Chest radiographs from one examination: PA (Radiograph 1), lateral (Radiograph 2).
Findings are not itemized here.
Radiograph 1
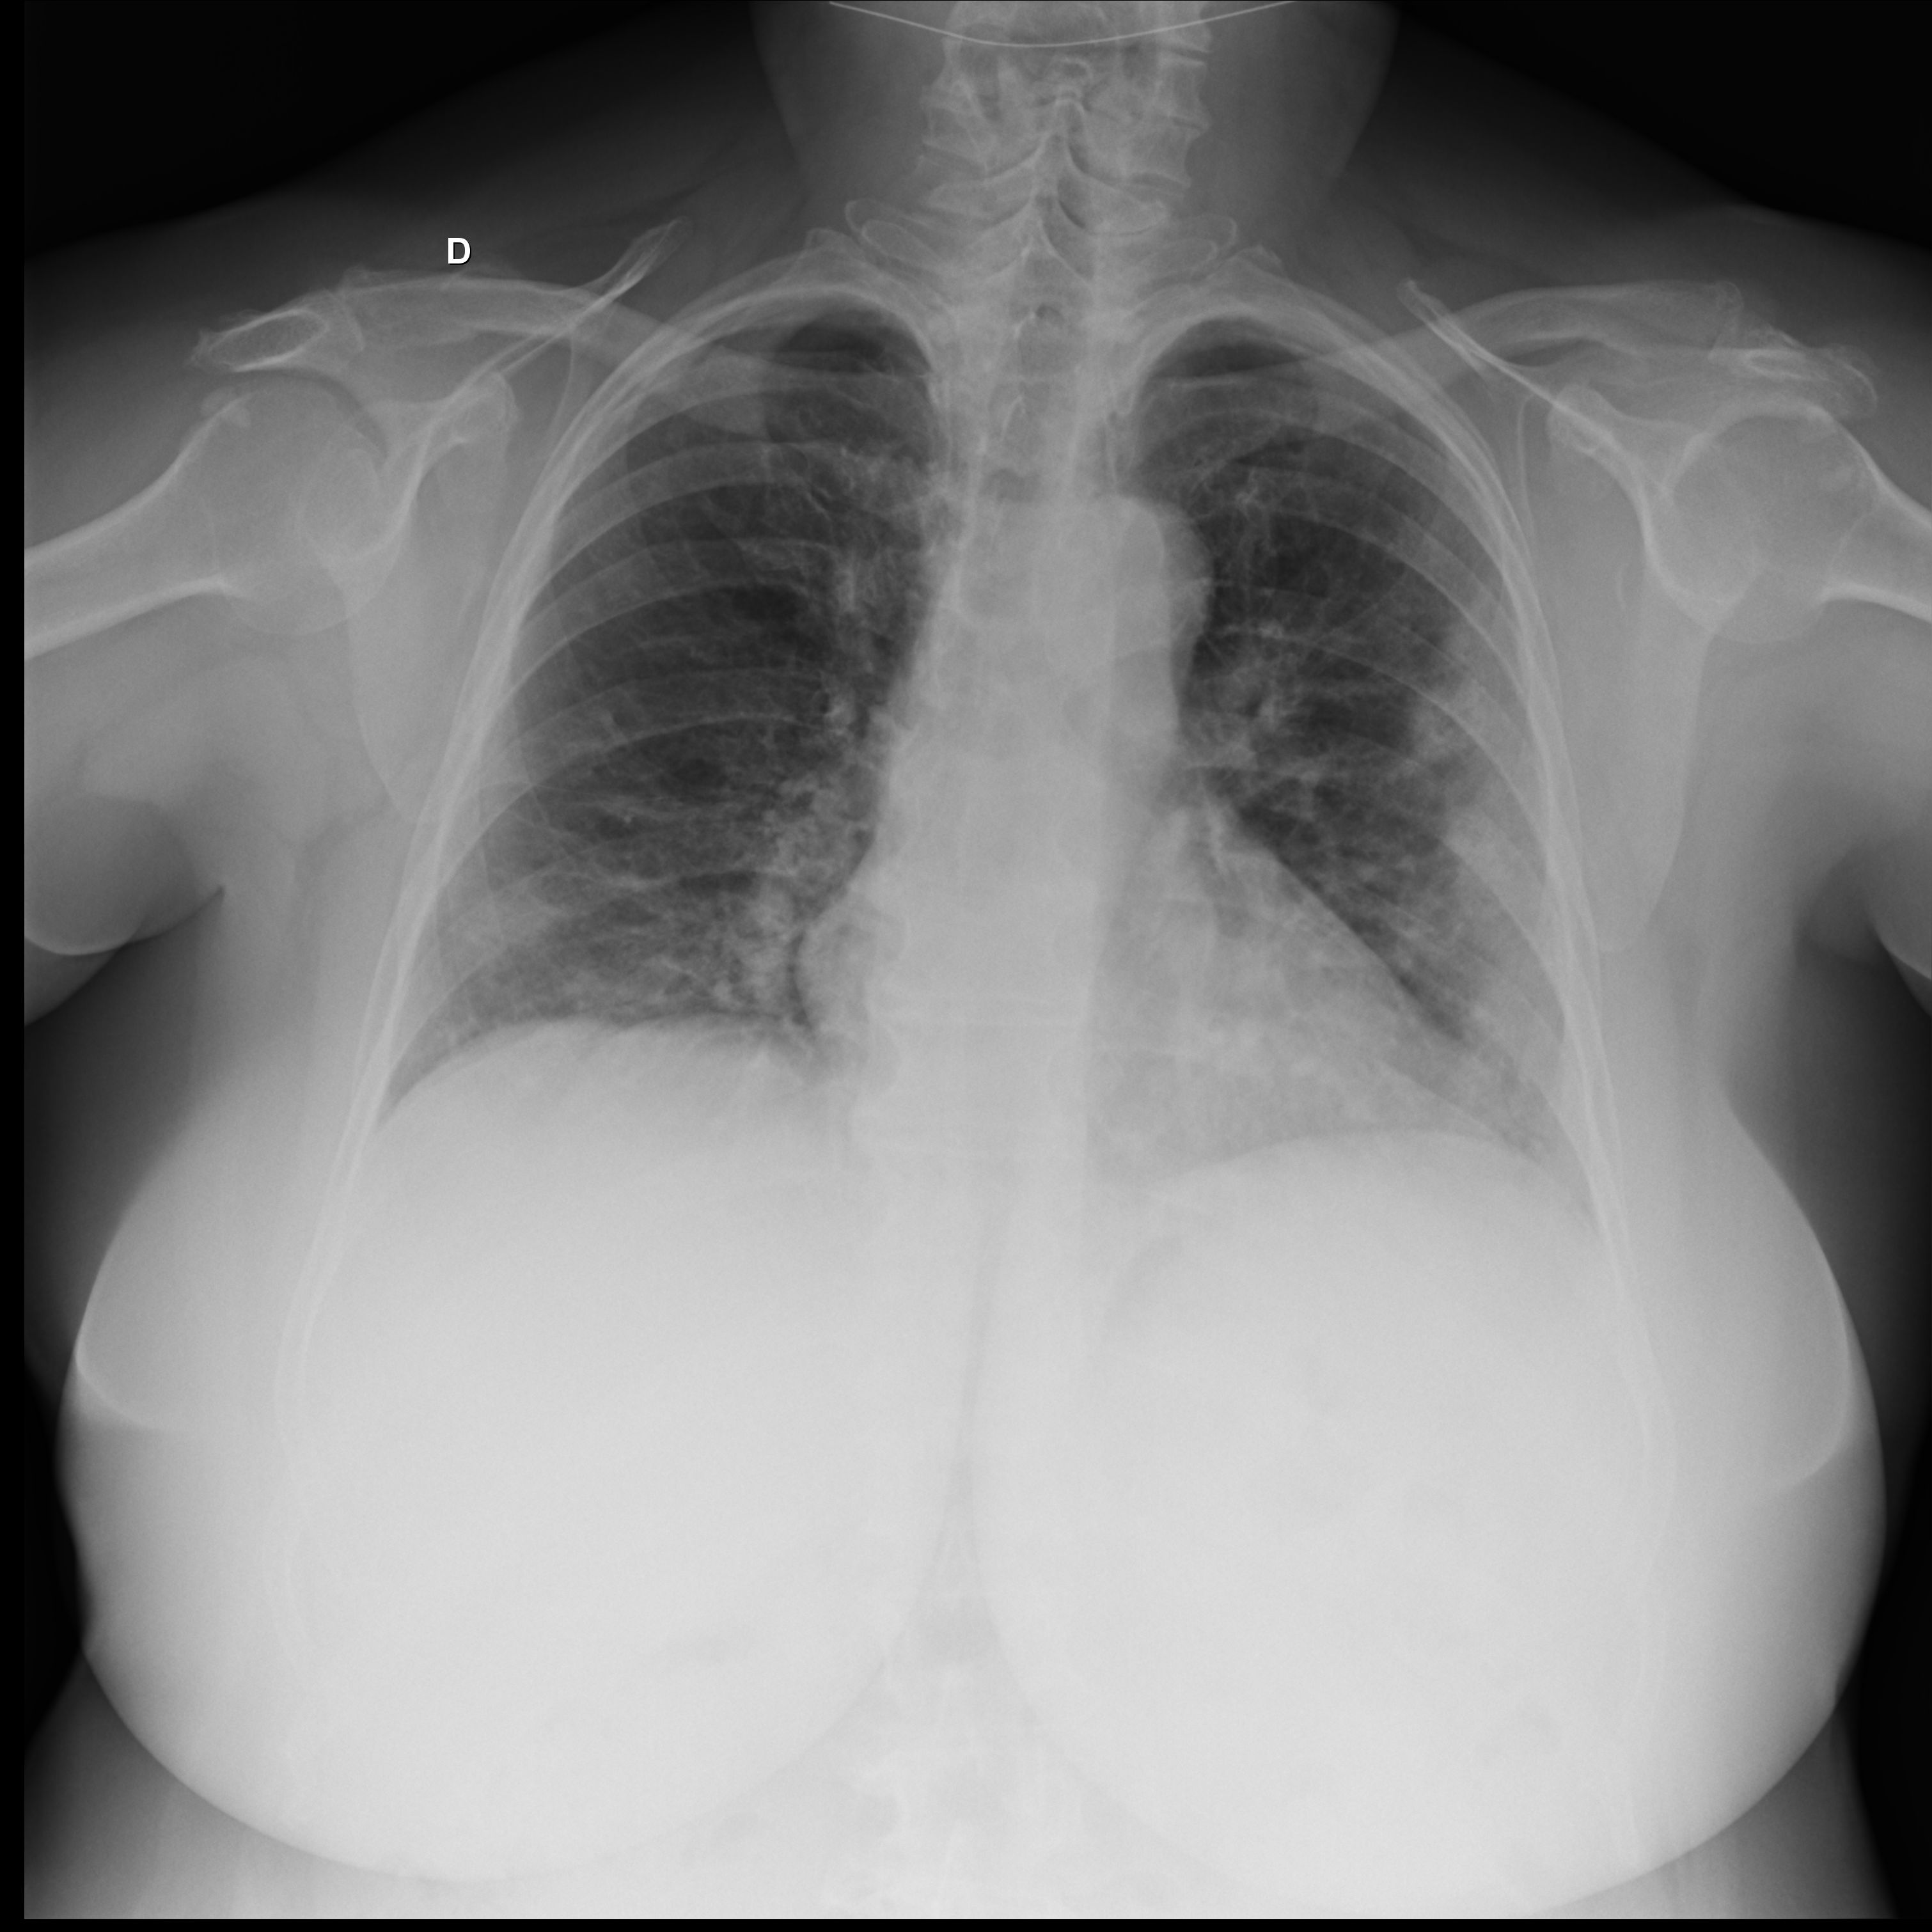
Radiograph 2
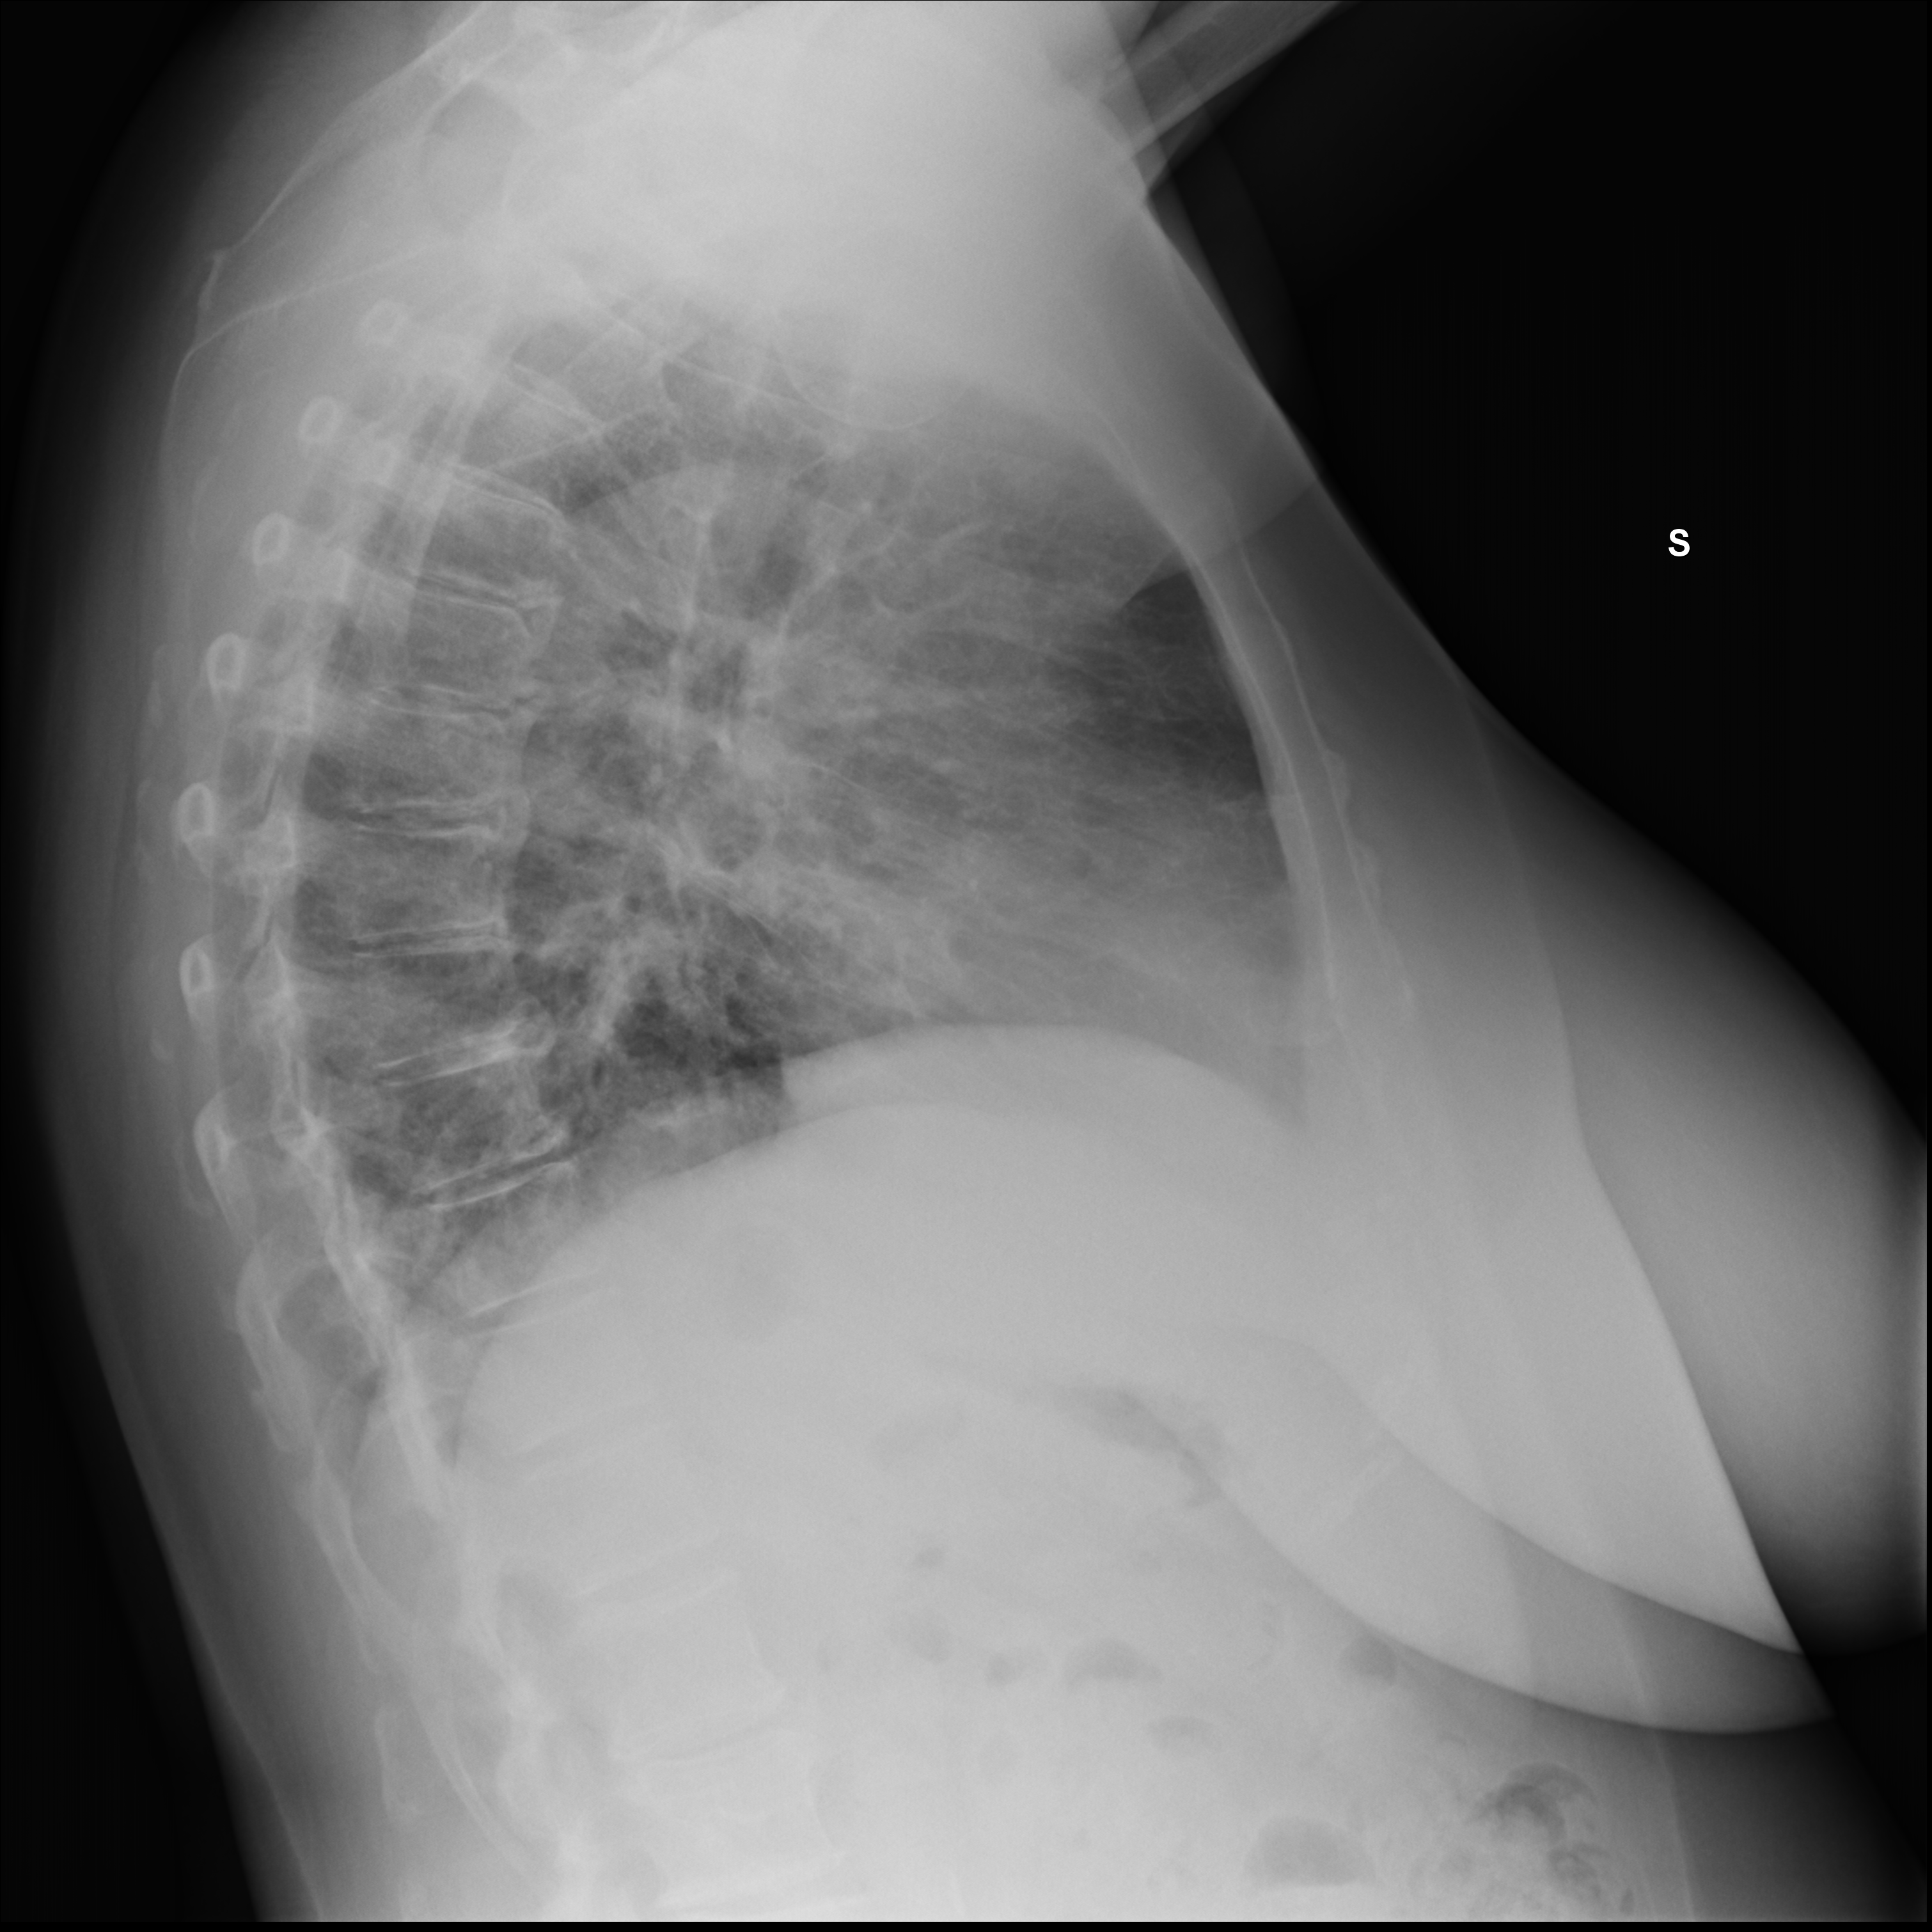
{"covid19_swab": "positive"}